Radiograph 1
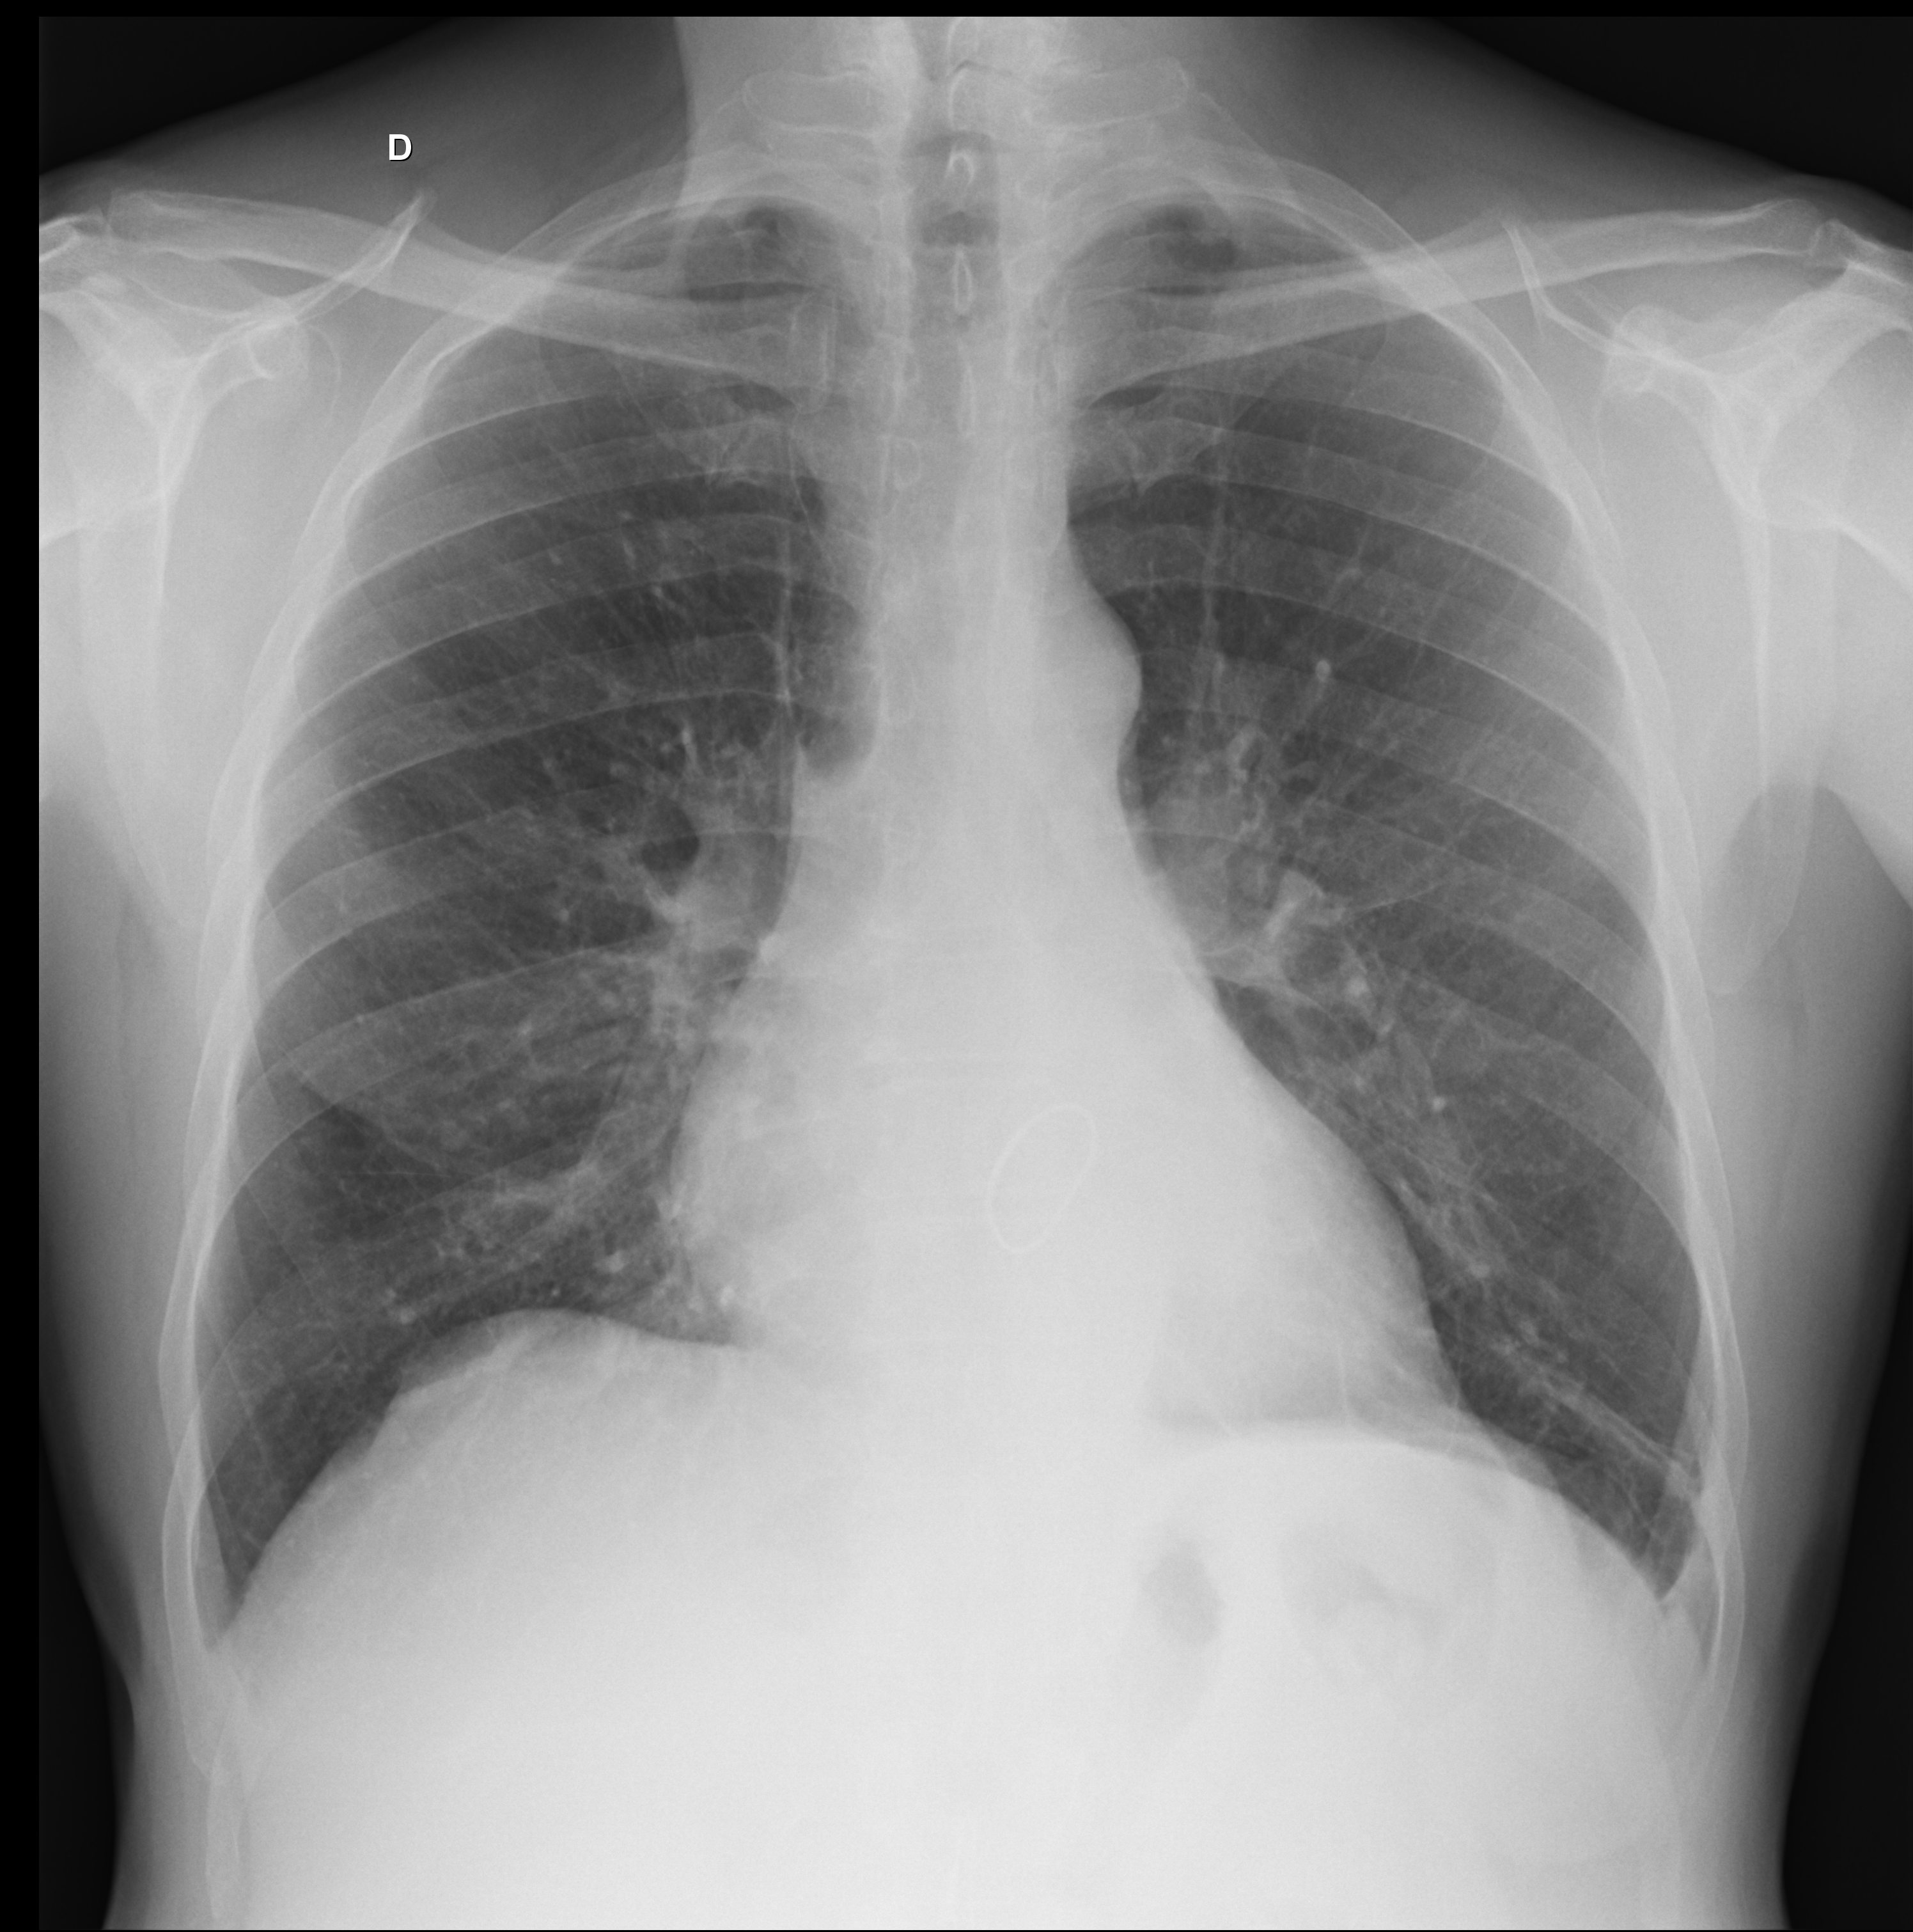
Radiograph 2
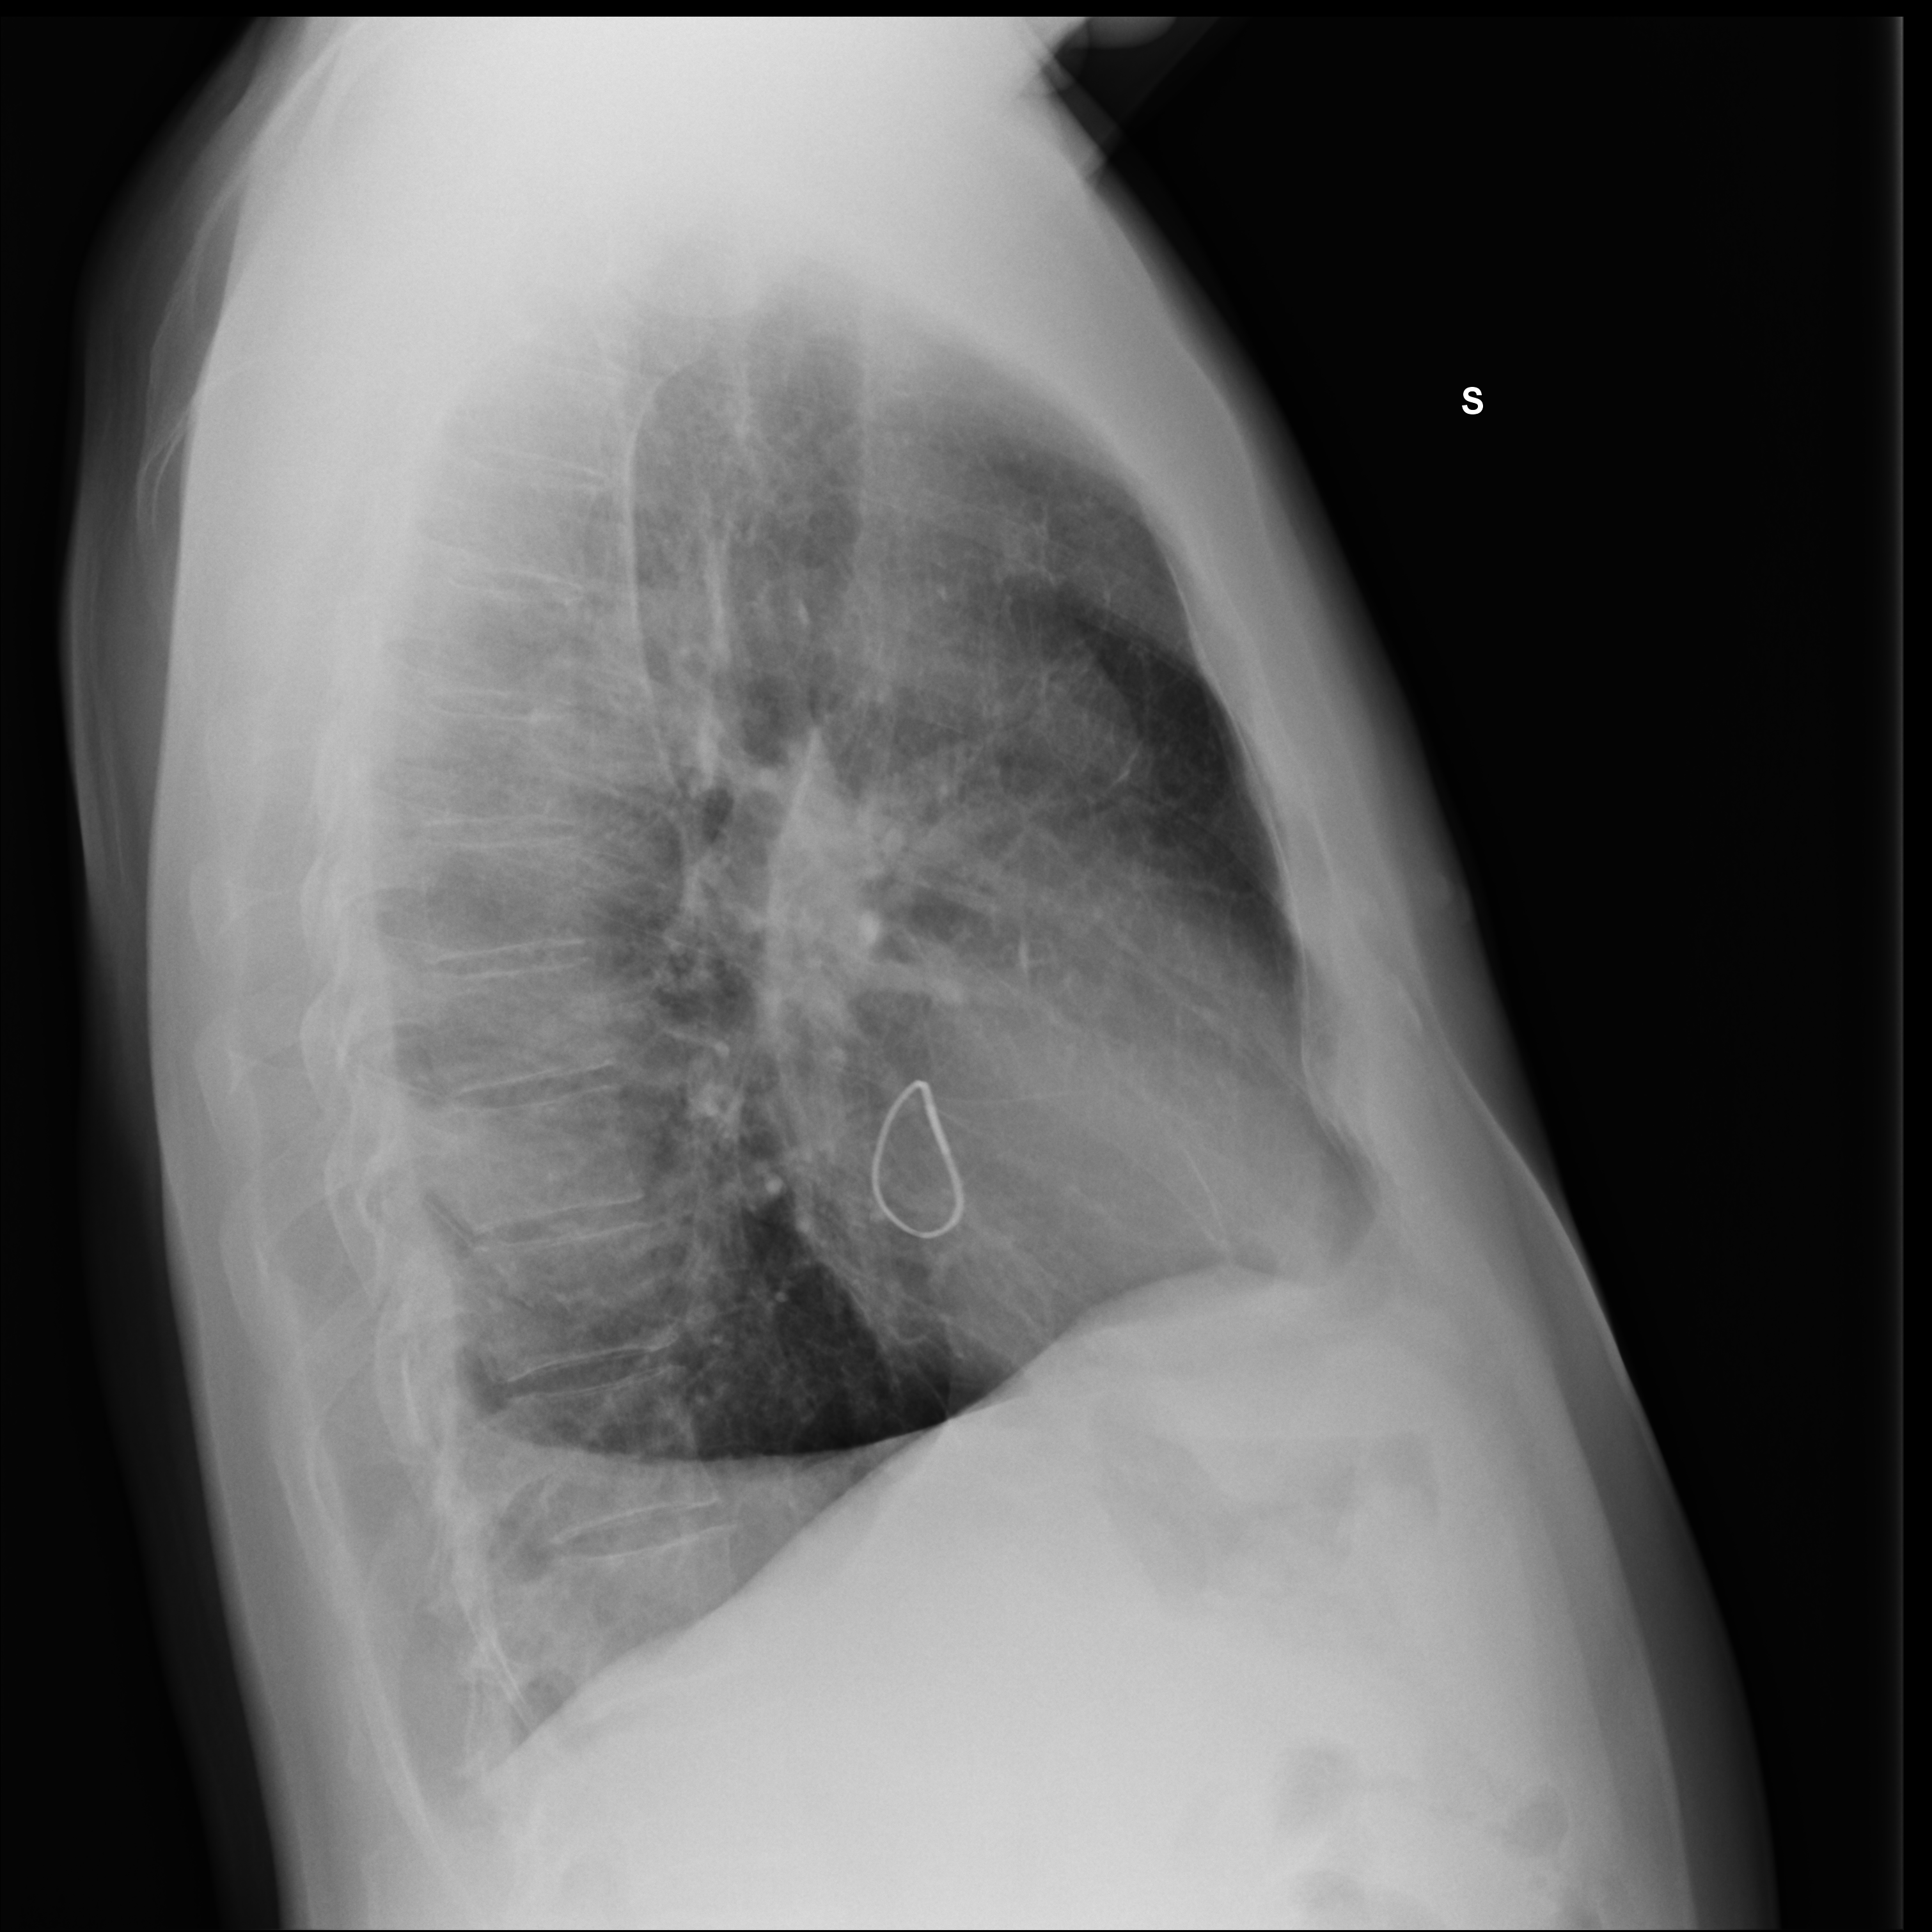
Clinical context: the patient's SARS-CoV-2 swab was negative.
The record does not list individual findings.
Chest X-ray, two images: PA (Radiograph 1), lateral (Radiograph 2).
The examination was classed as showing a radiological finding.